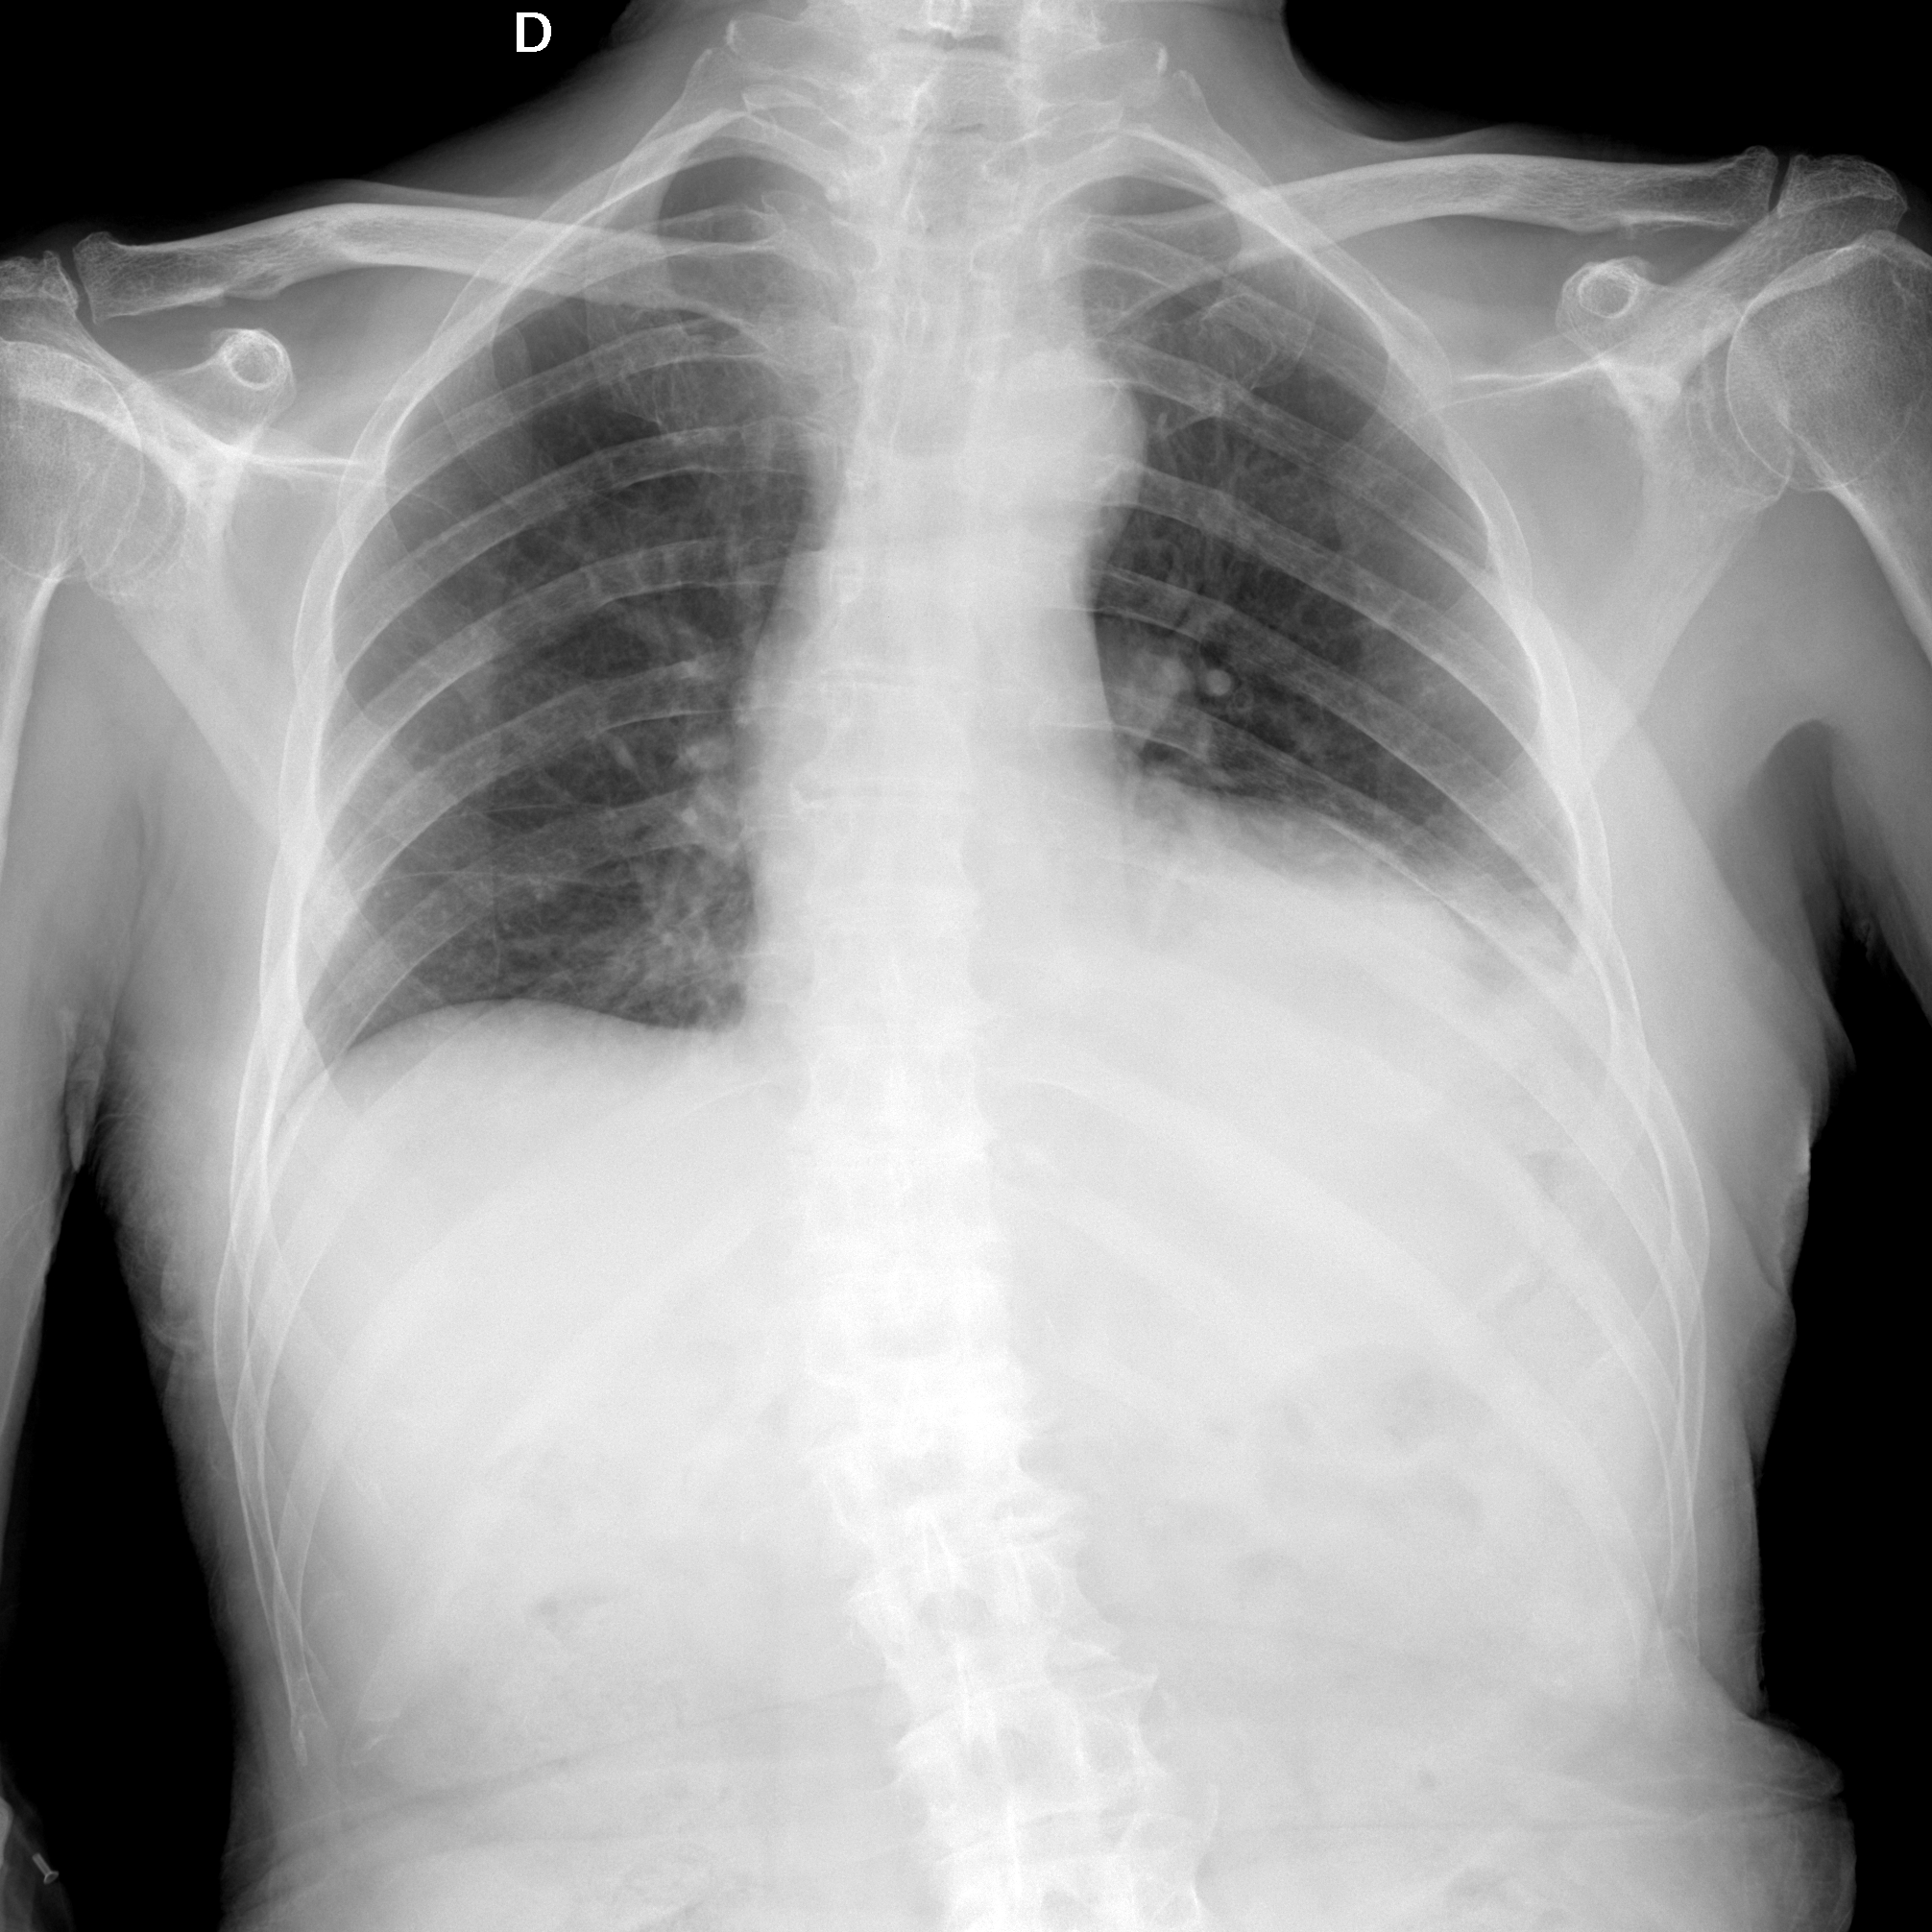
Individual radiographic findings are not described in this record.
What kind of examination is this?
Examination: chest radiograph, single AP view.
A nasopharyngeal swab confirmed SARS-CoV-2 infection in this patient.